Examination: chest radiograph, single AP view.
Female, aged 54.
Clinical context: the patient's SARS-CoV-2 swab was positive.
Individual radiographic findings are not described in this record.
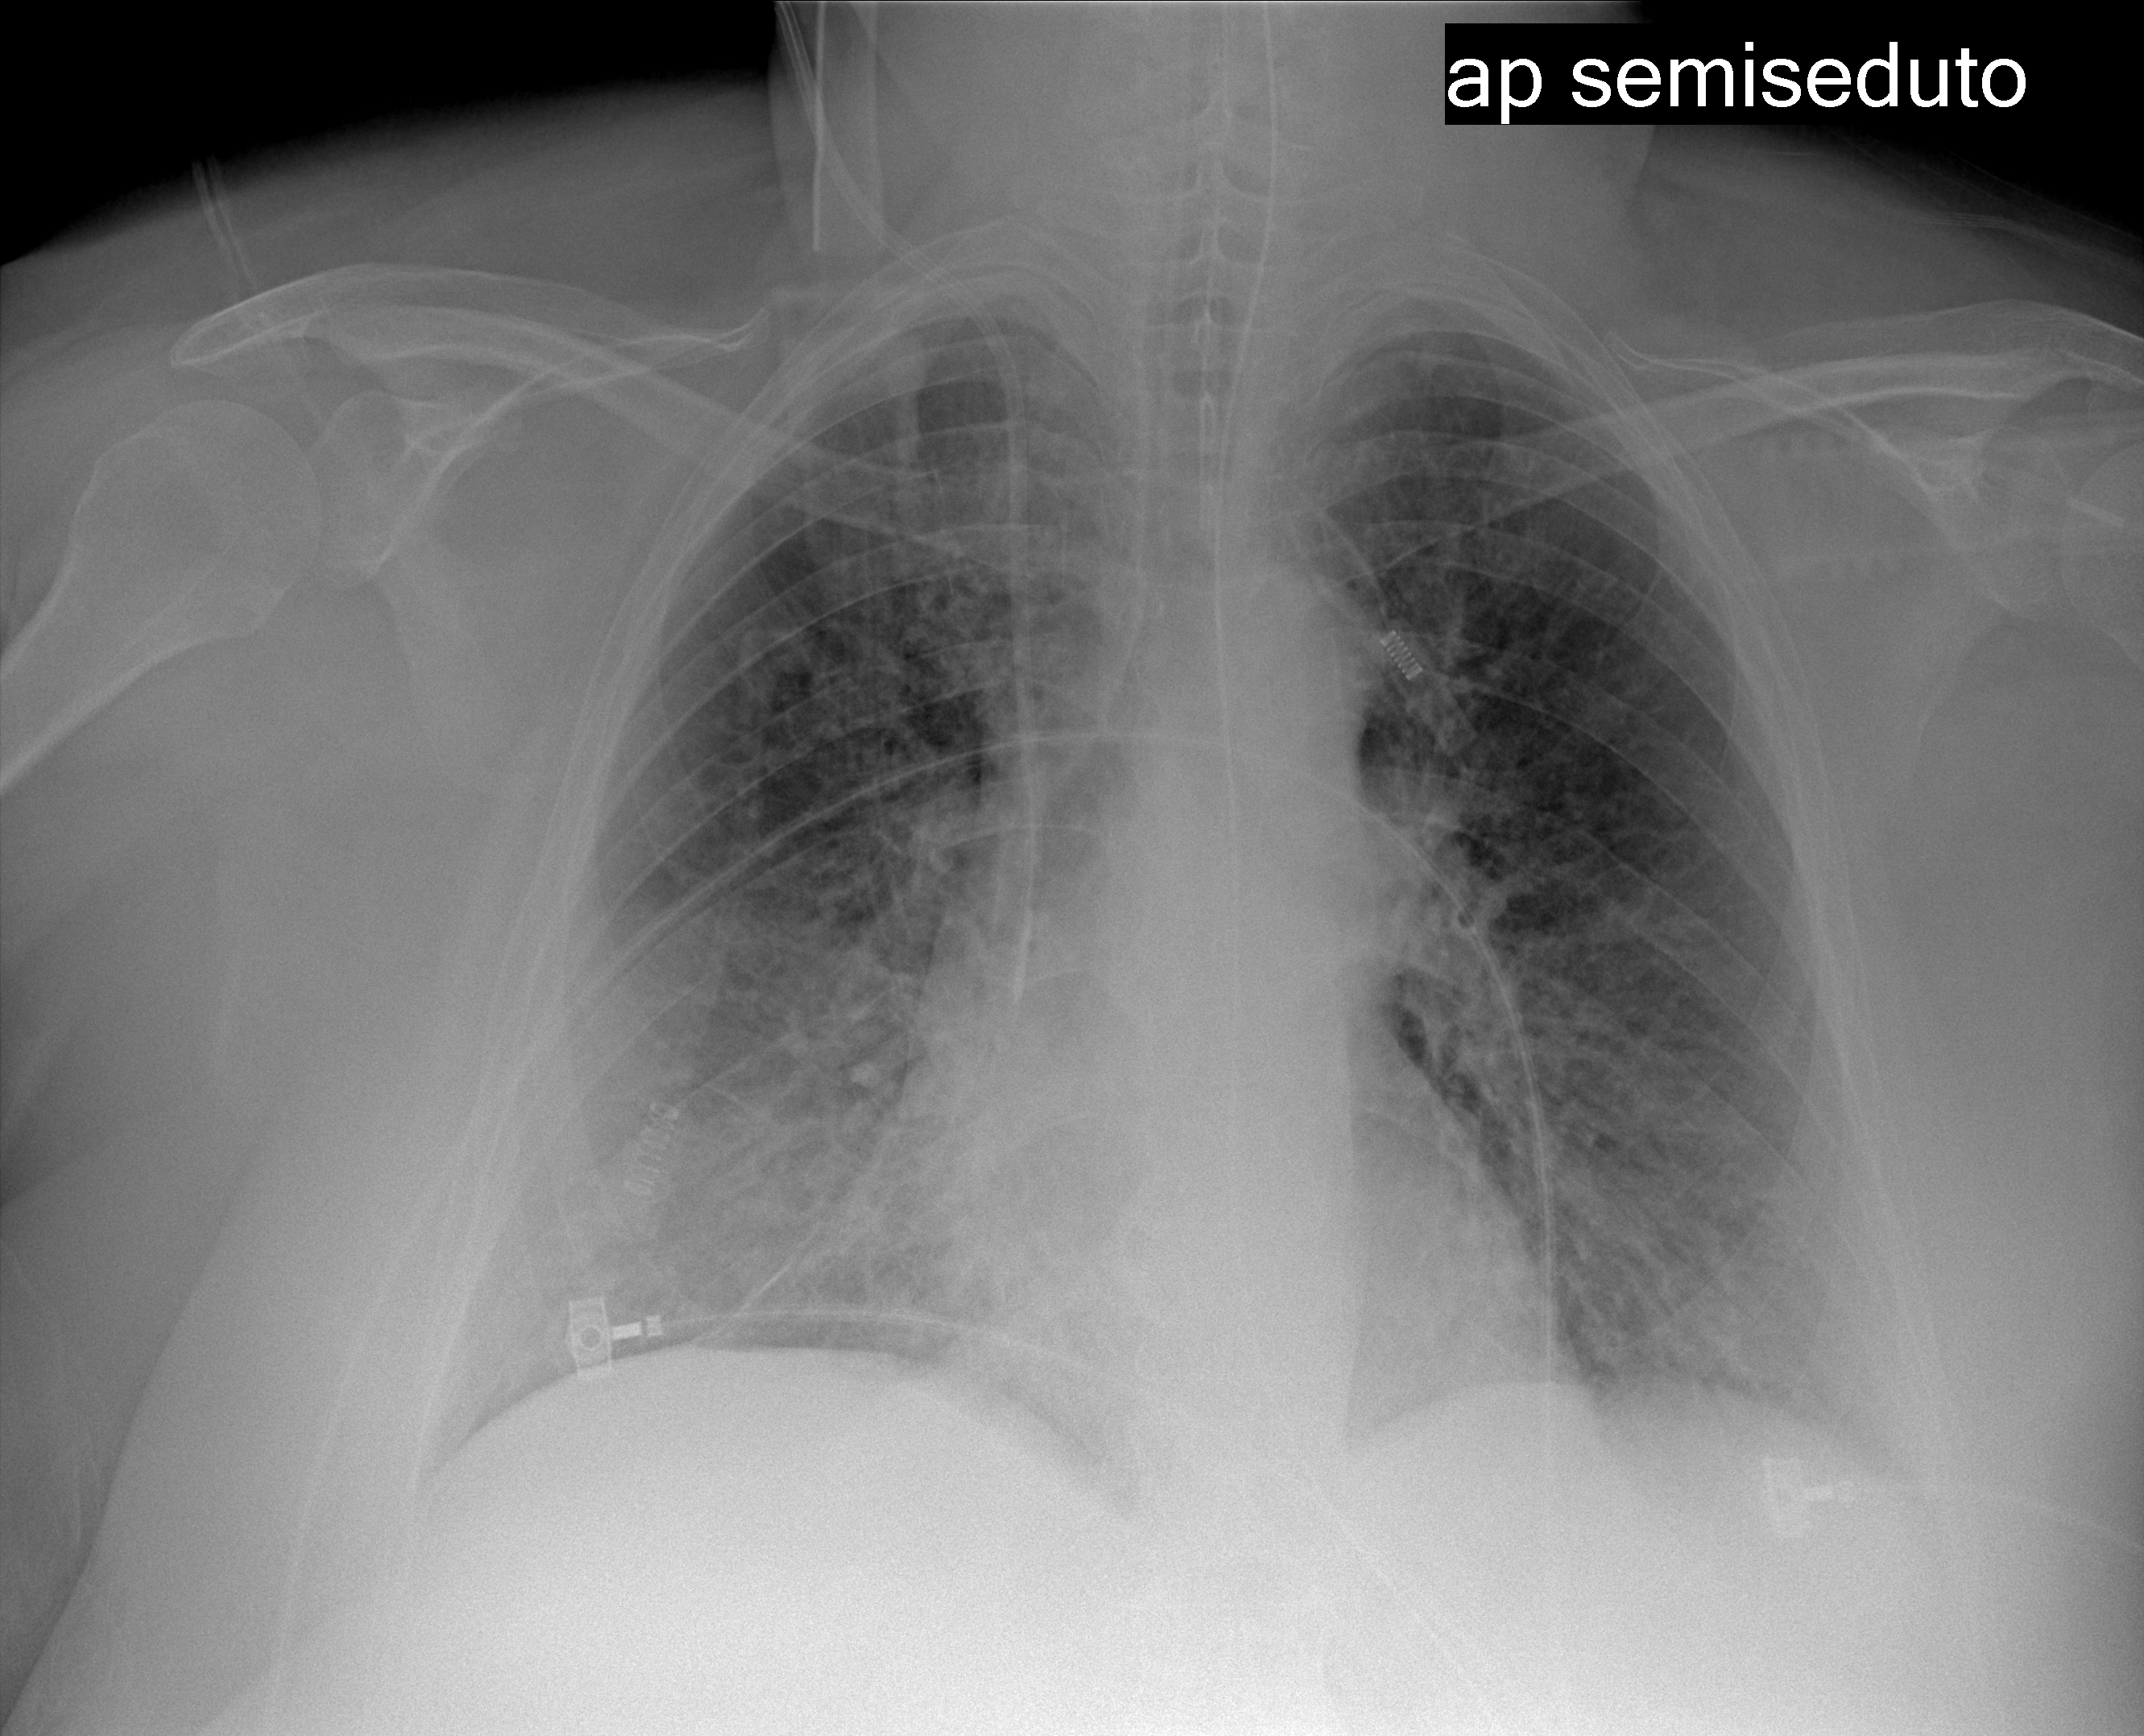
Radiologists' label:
Abnormal finding present.